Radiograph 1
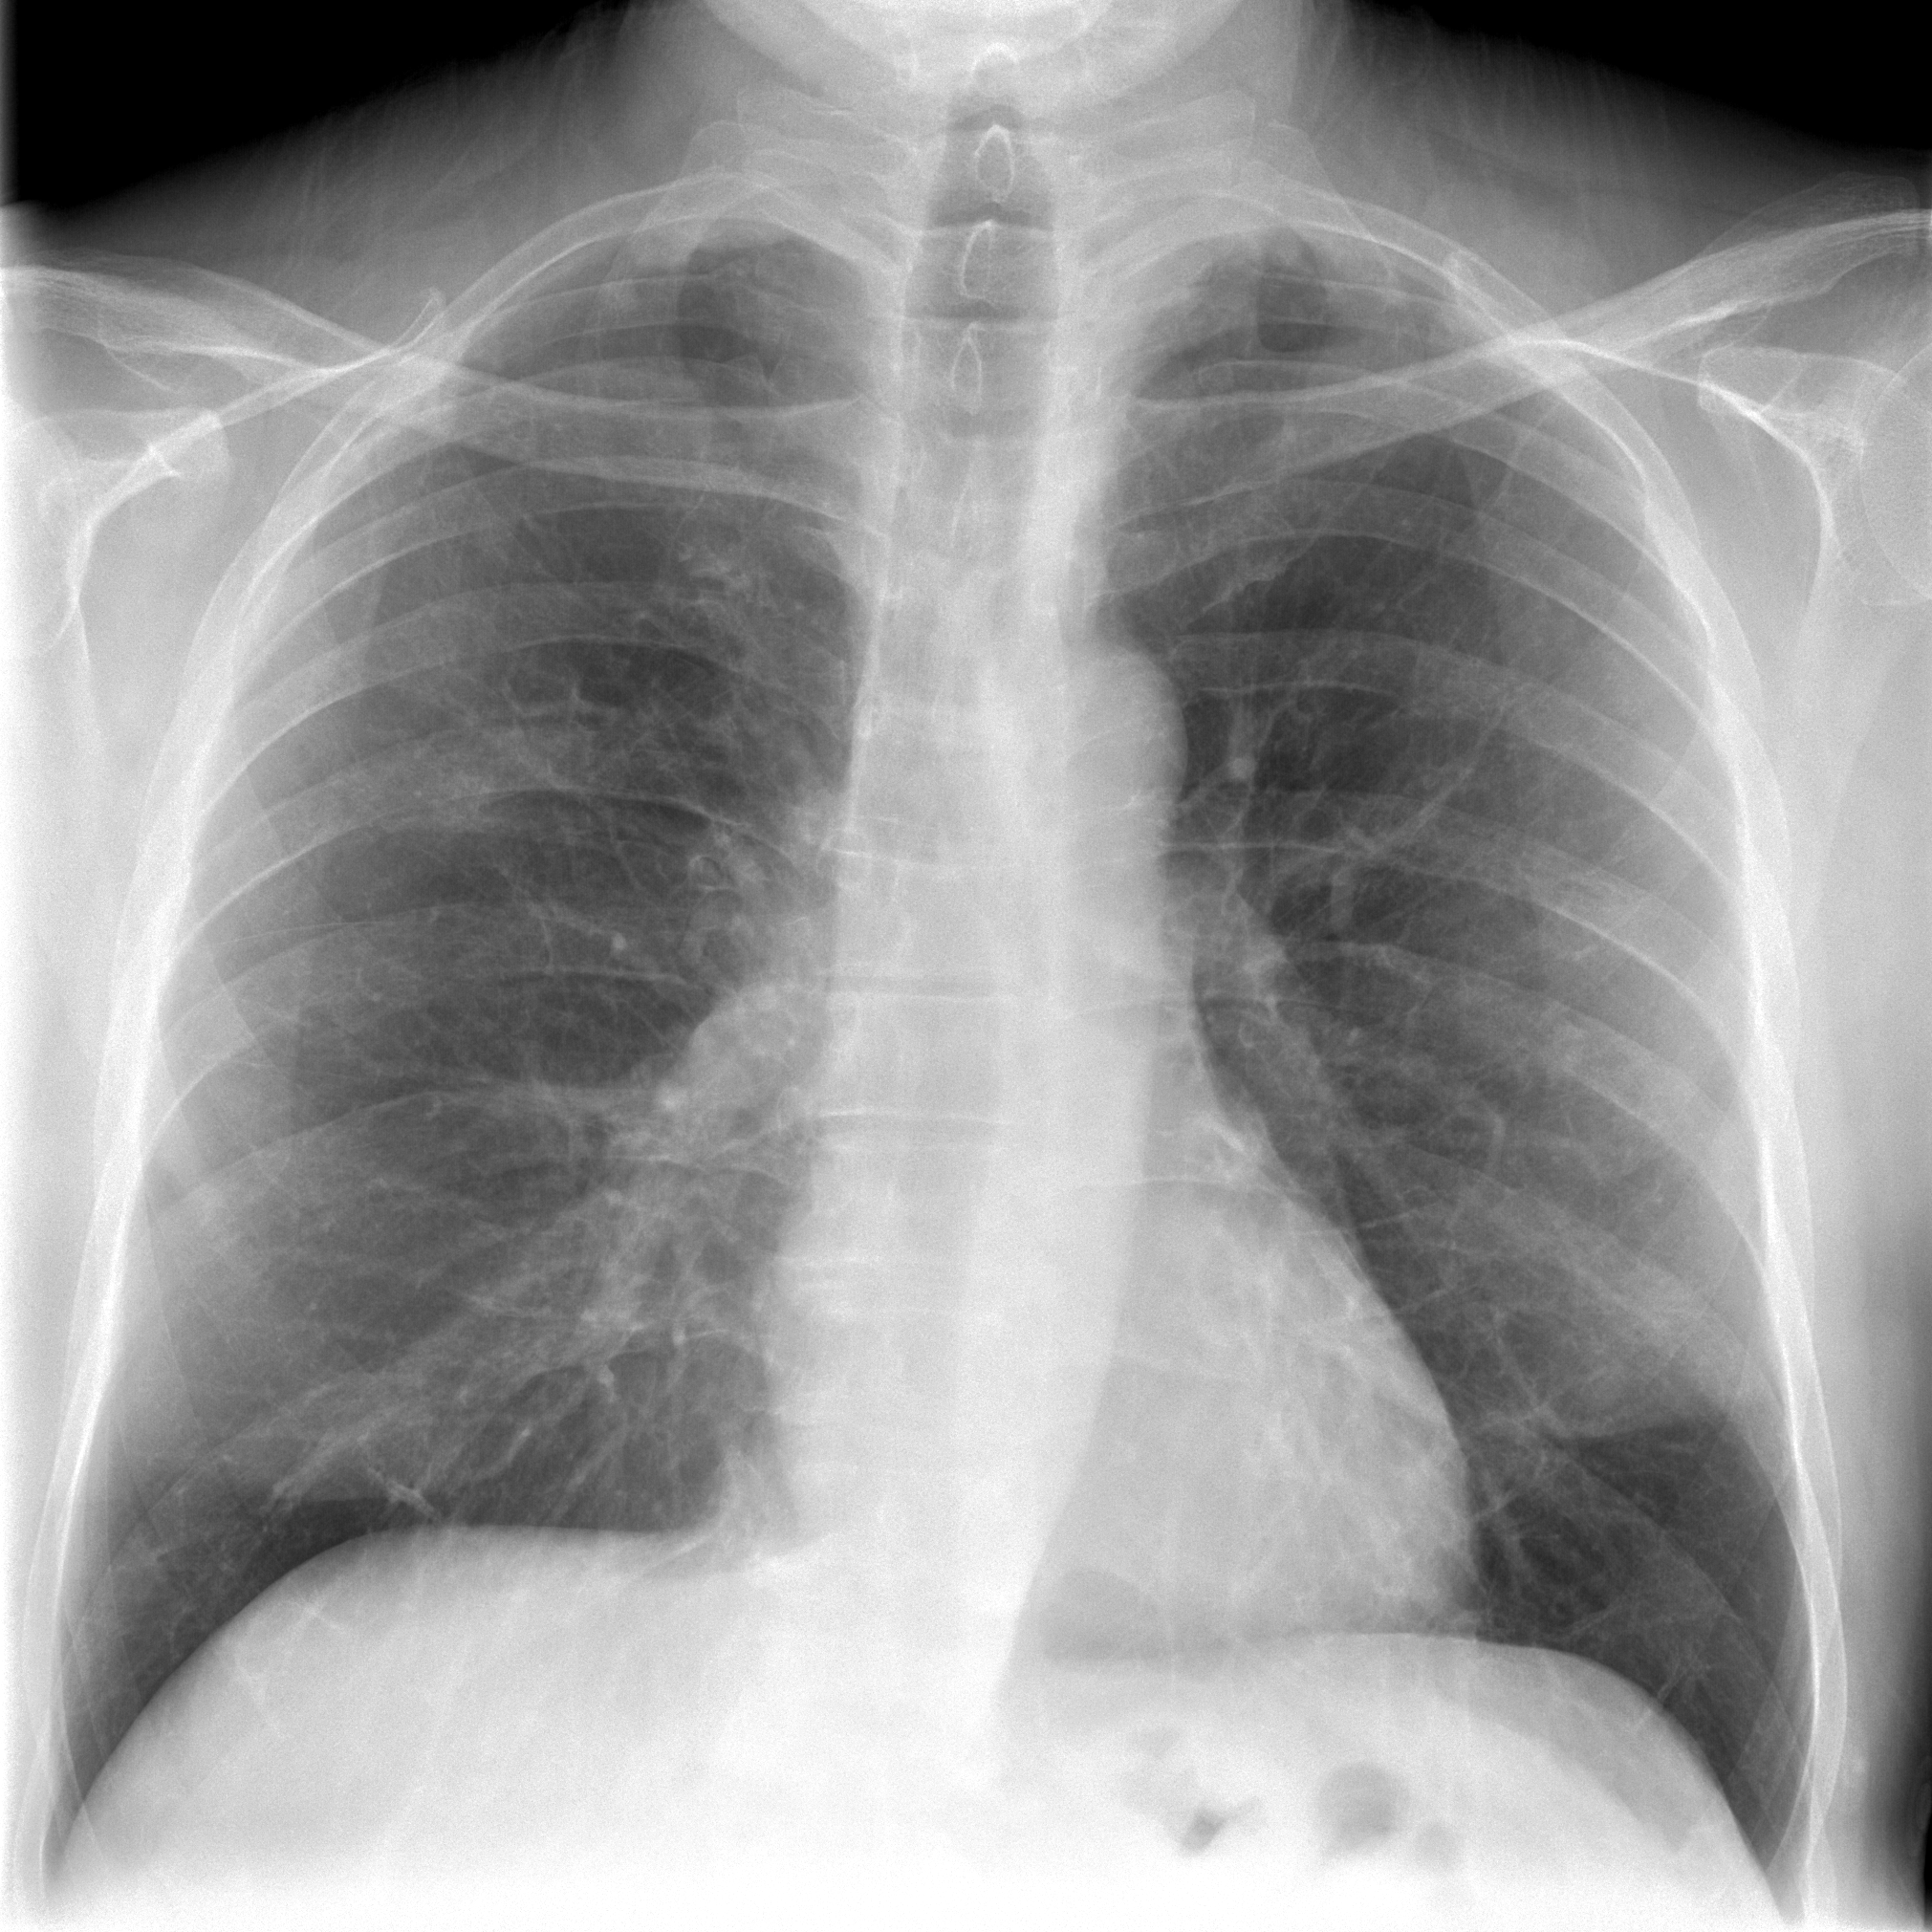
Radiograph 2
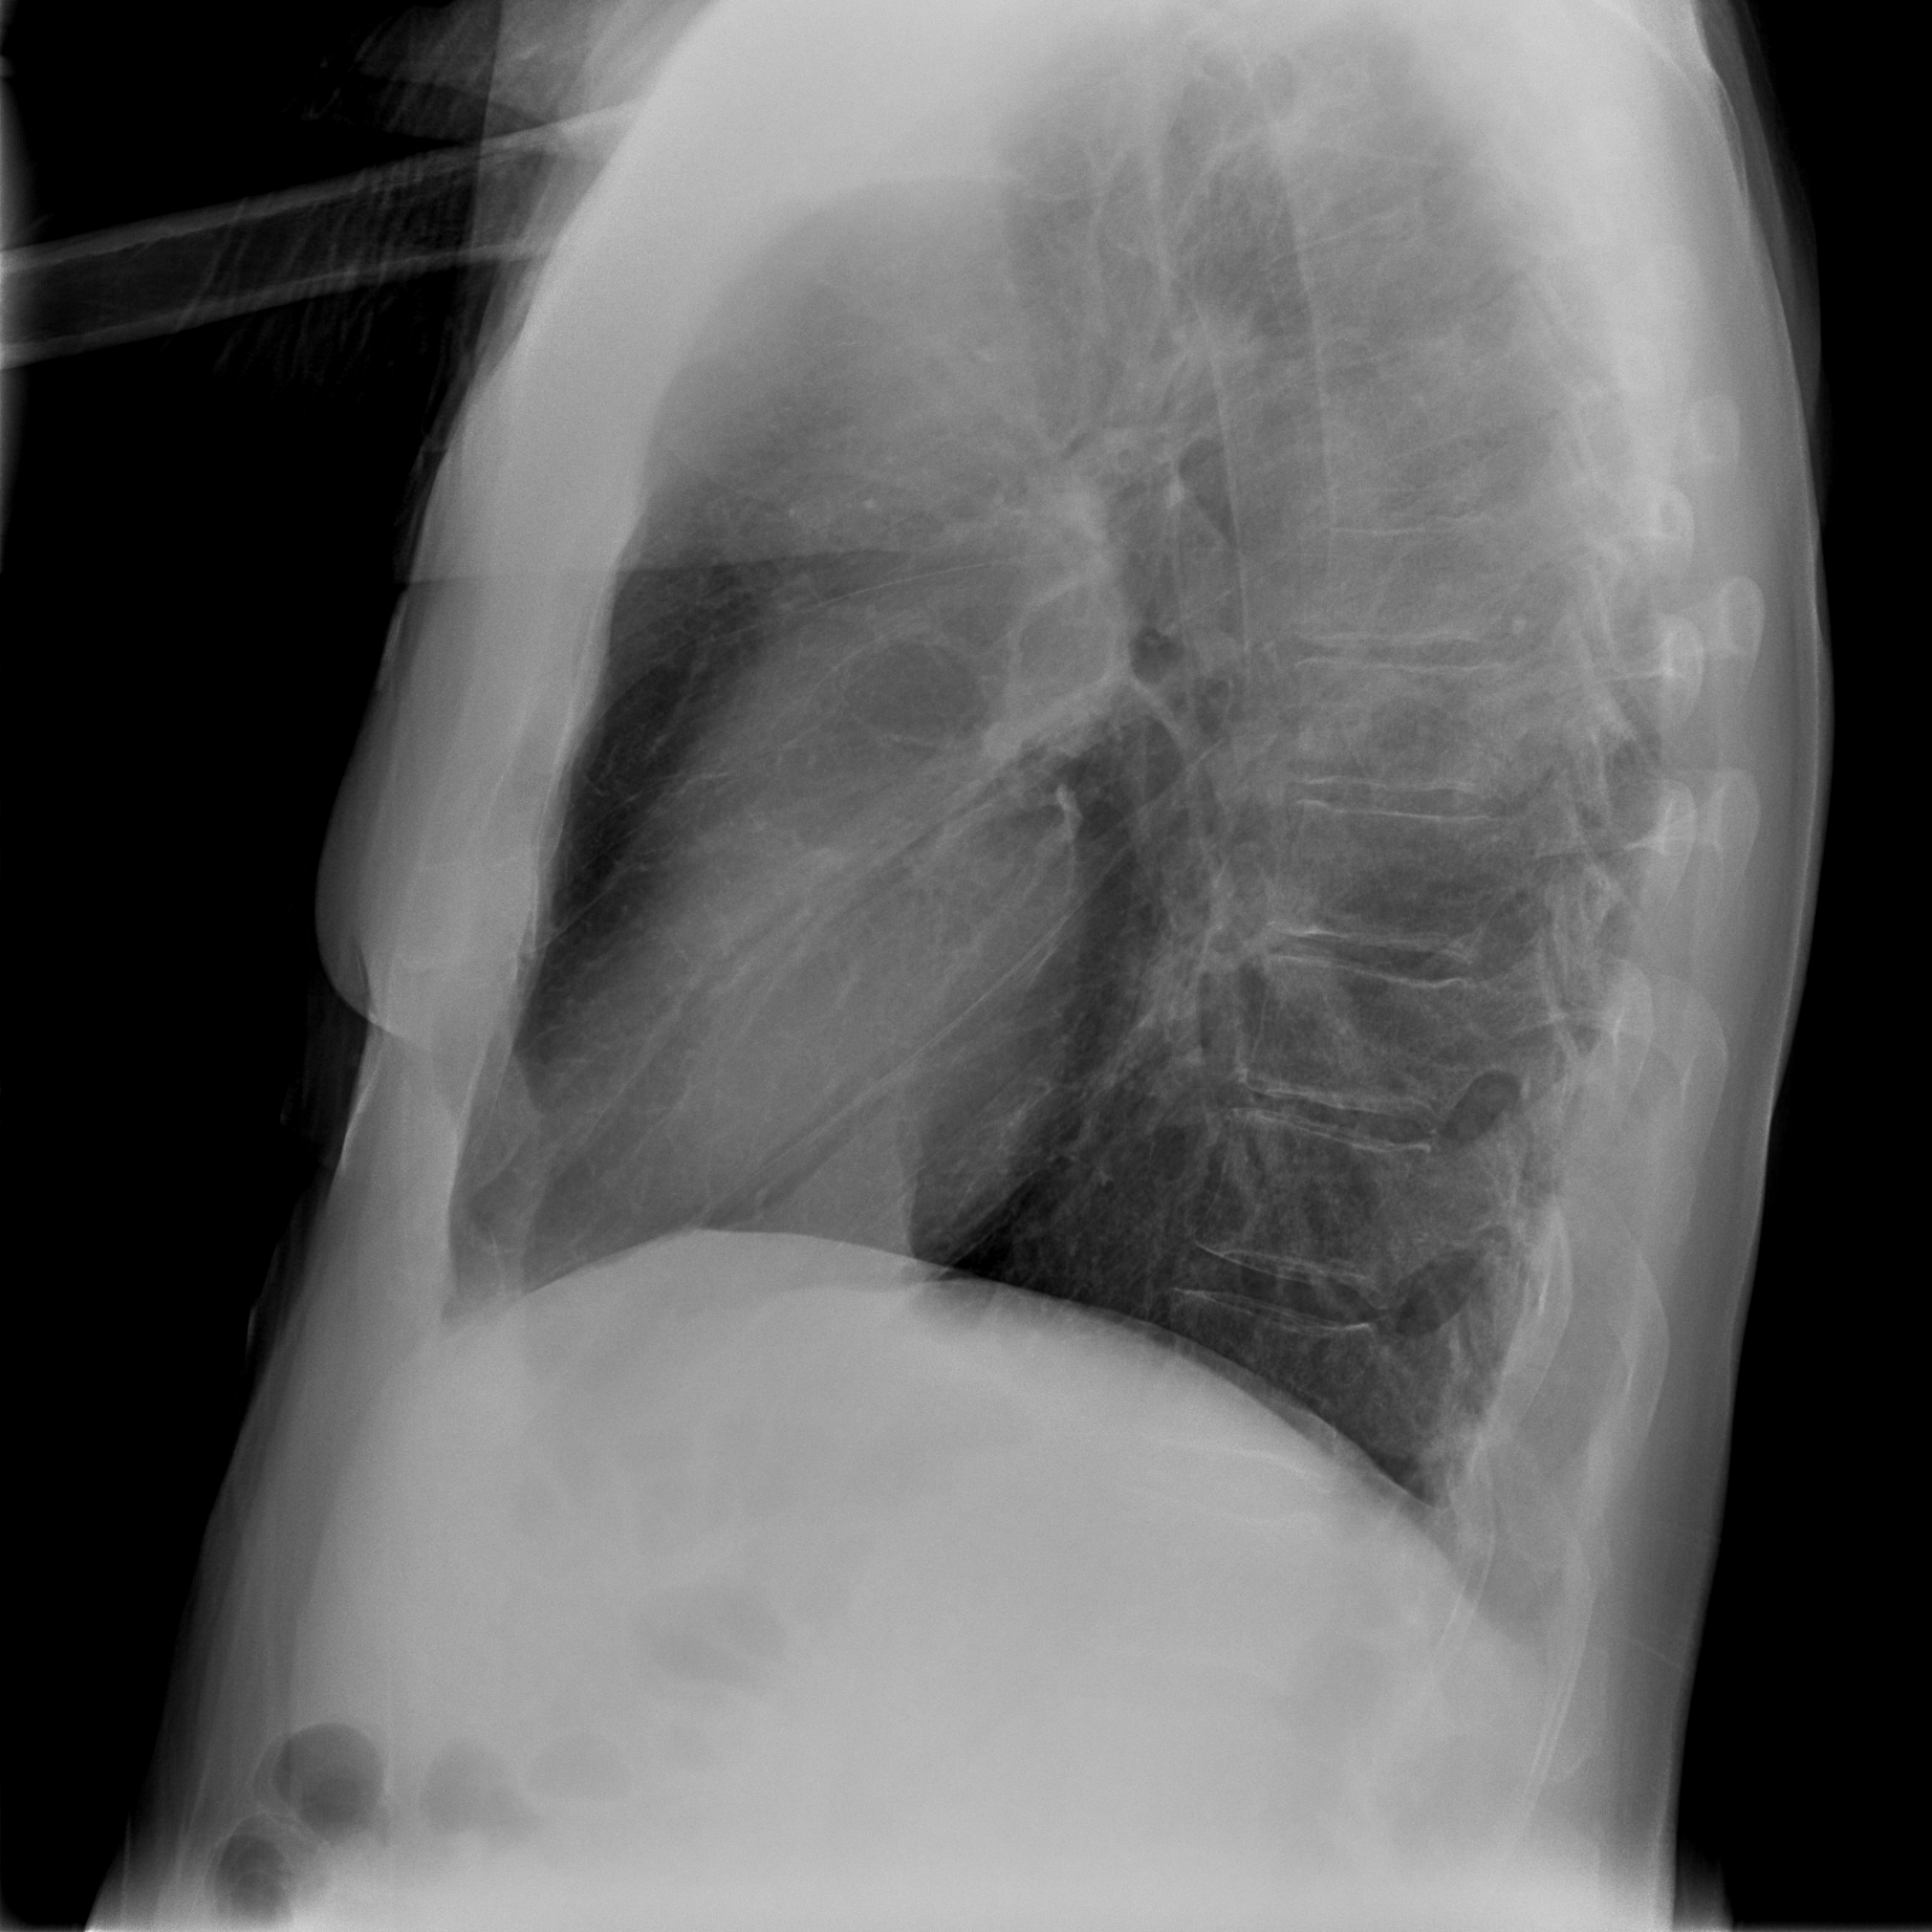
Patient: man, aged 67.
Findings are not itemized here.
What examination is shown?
Chest radiographs from one examination: PA (Radiograph 1), lateral (Radiograph 2).
Laboratory testing of a nasopharyngeal swab was positive for SARS-CoV-2.
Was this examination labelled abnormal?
No. The examination was labelled as showing no apparent lung abnormality.